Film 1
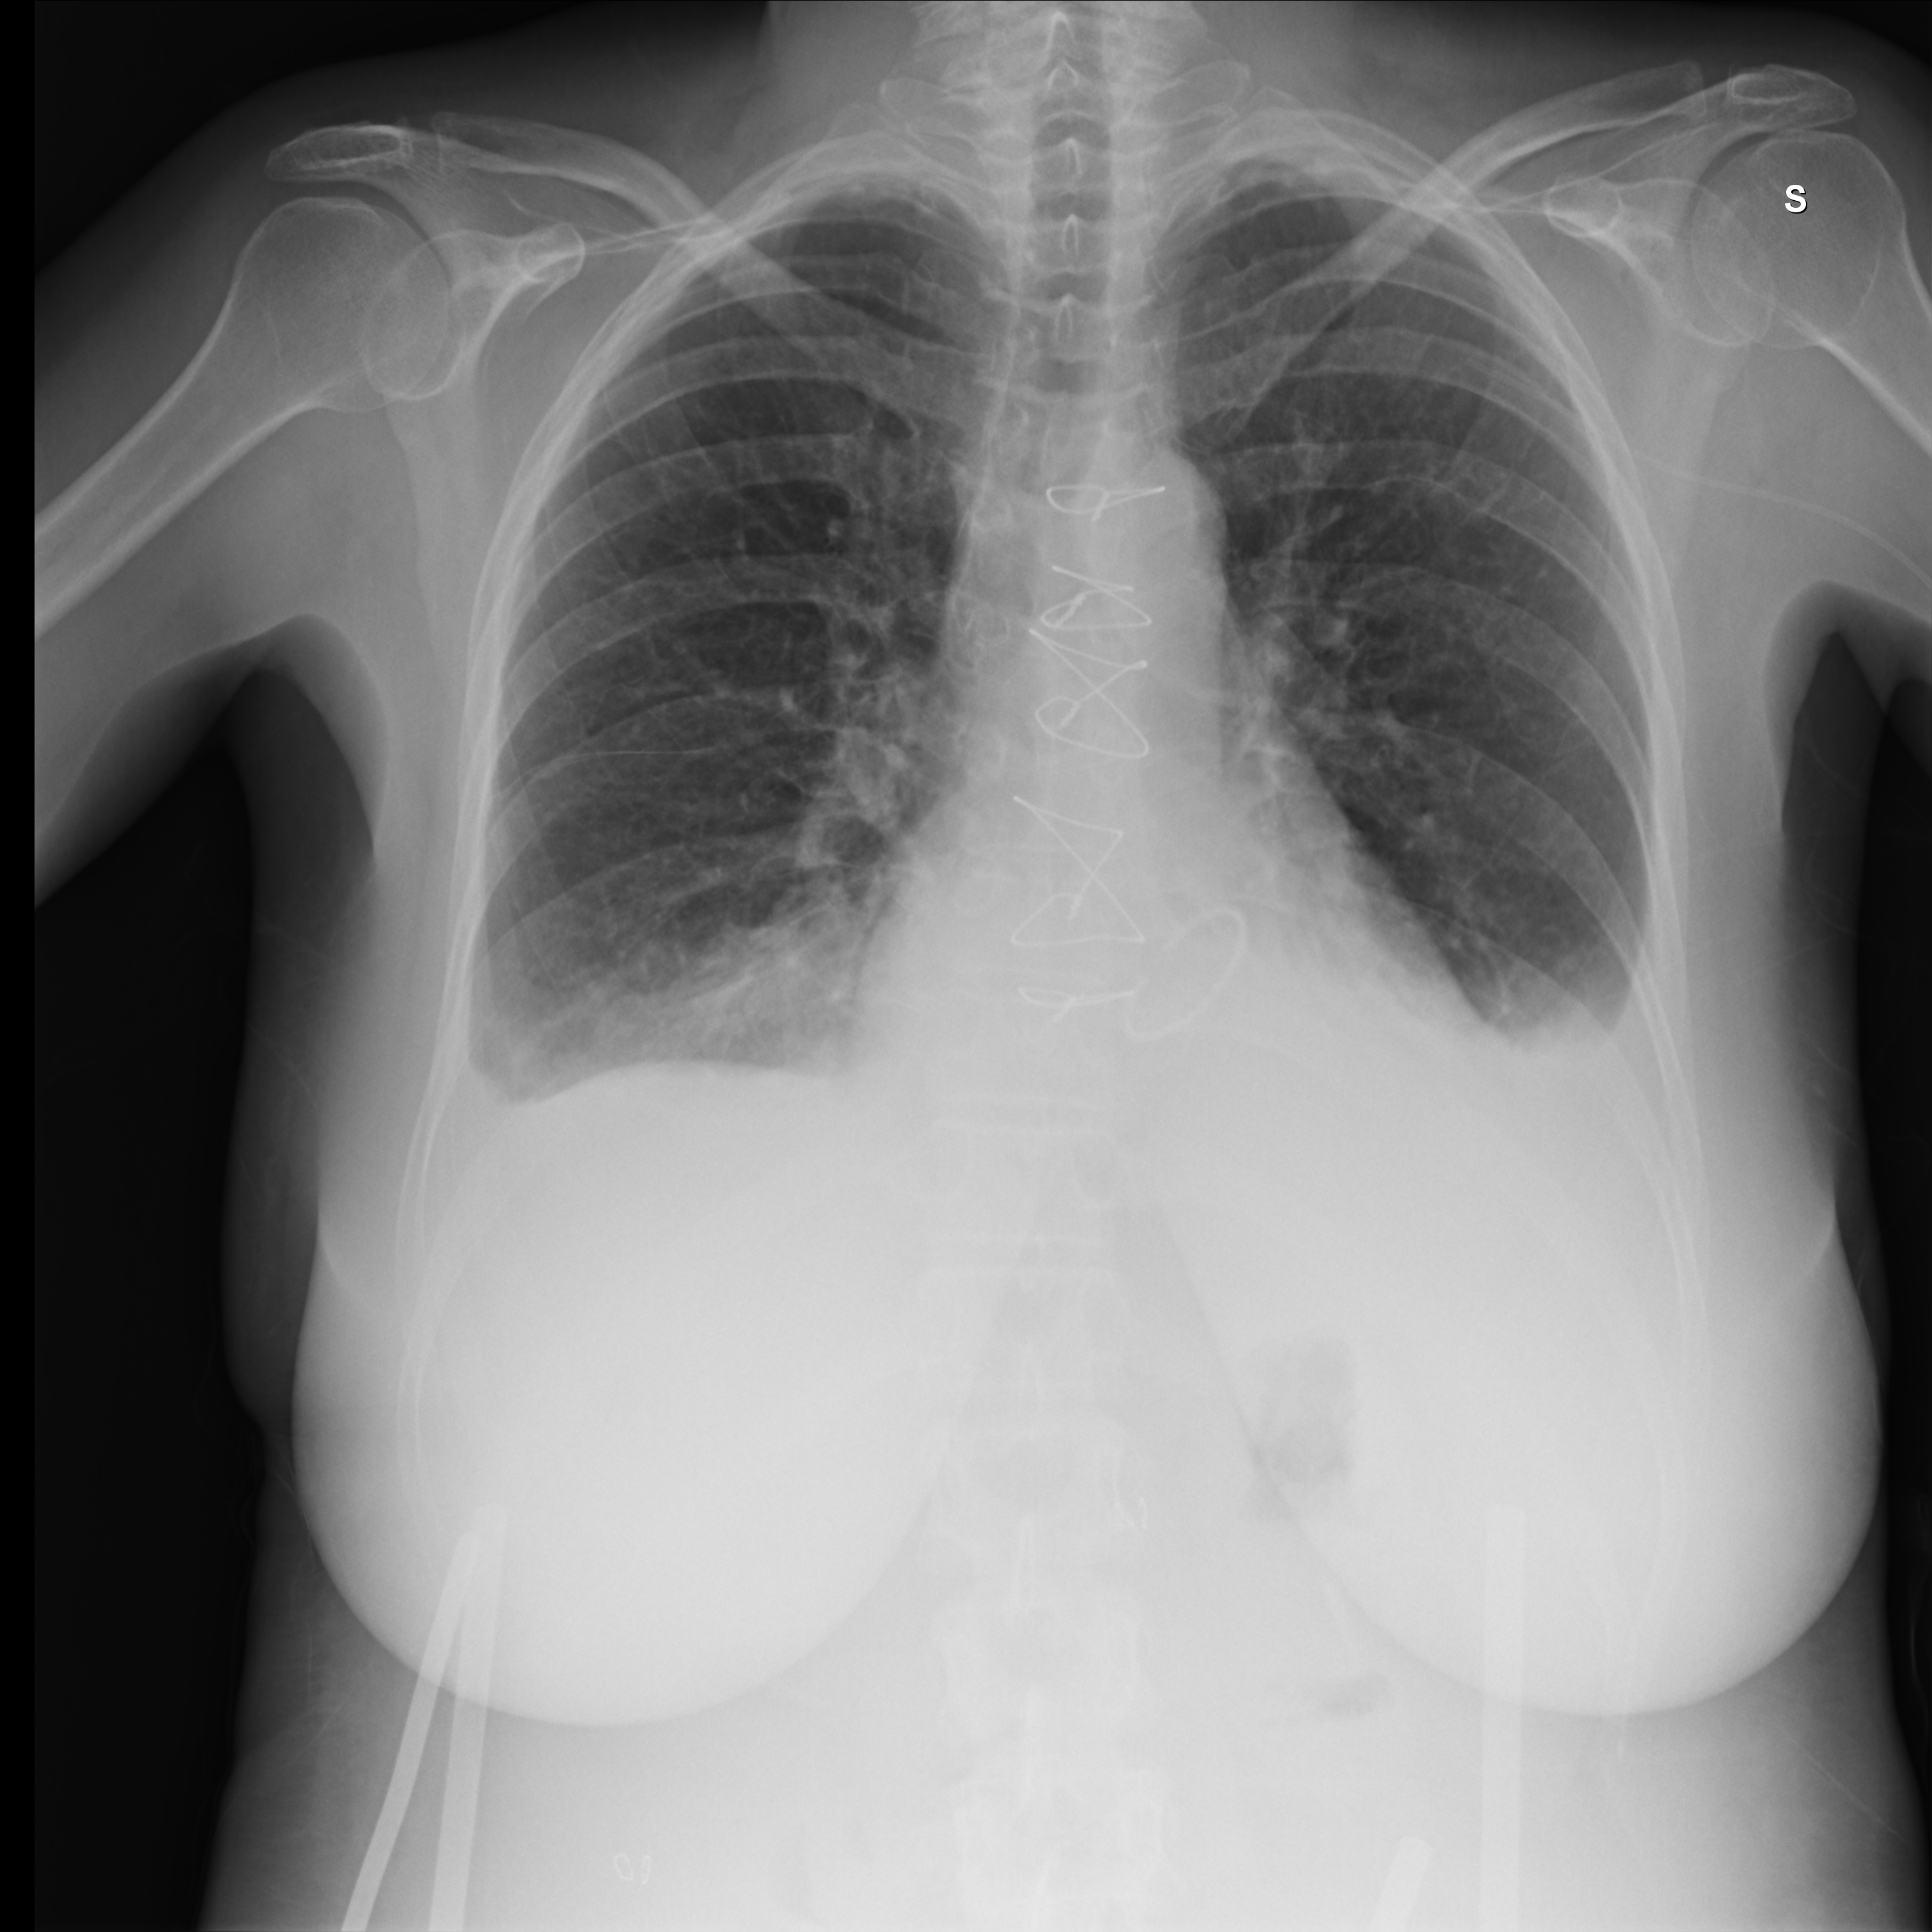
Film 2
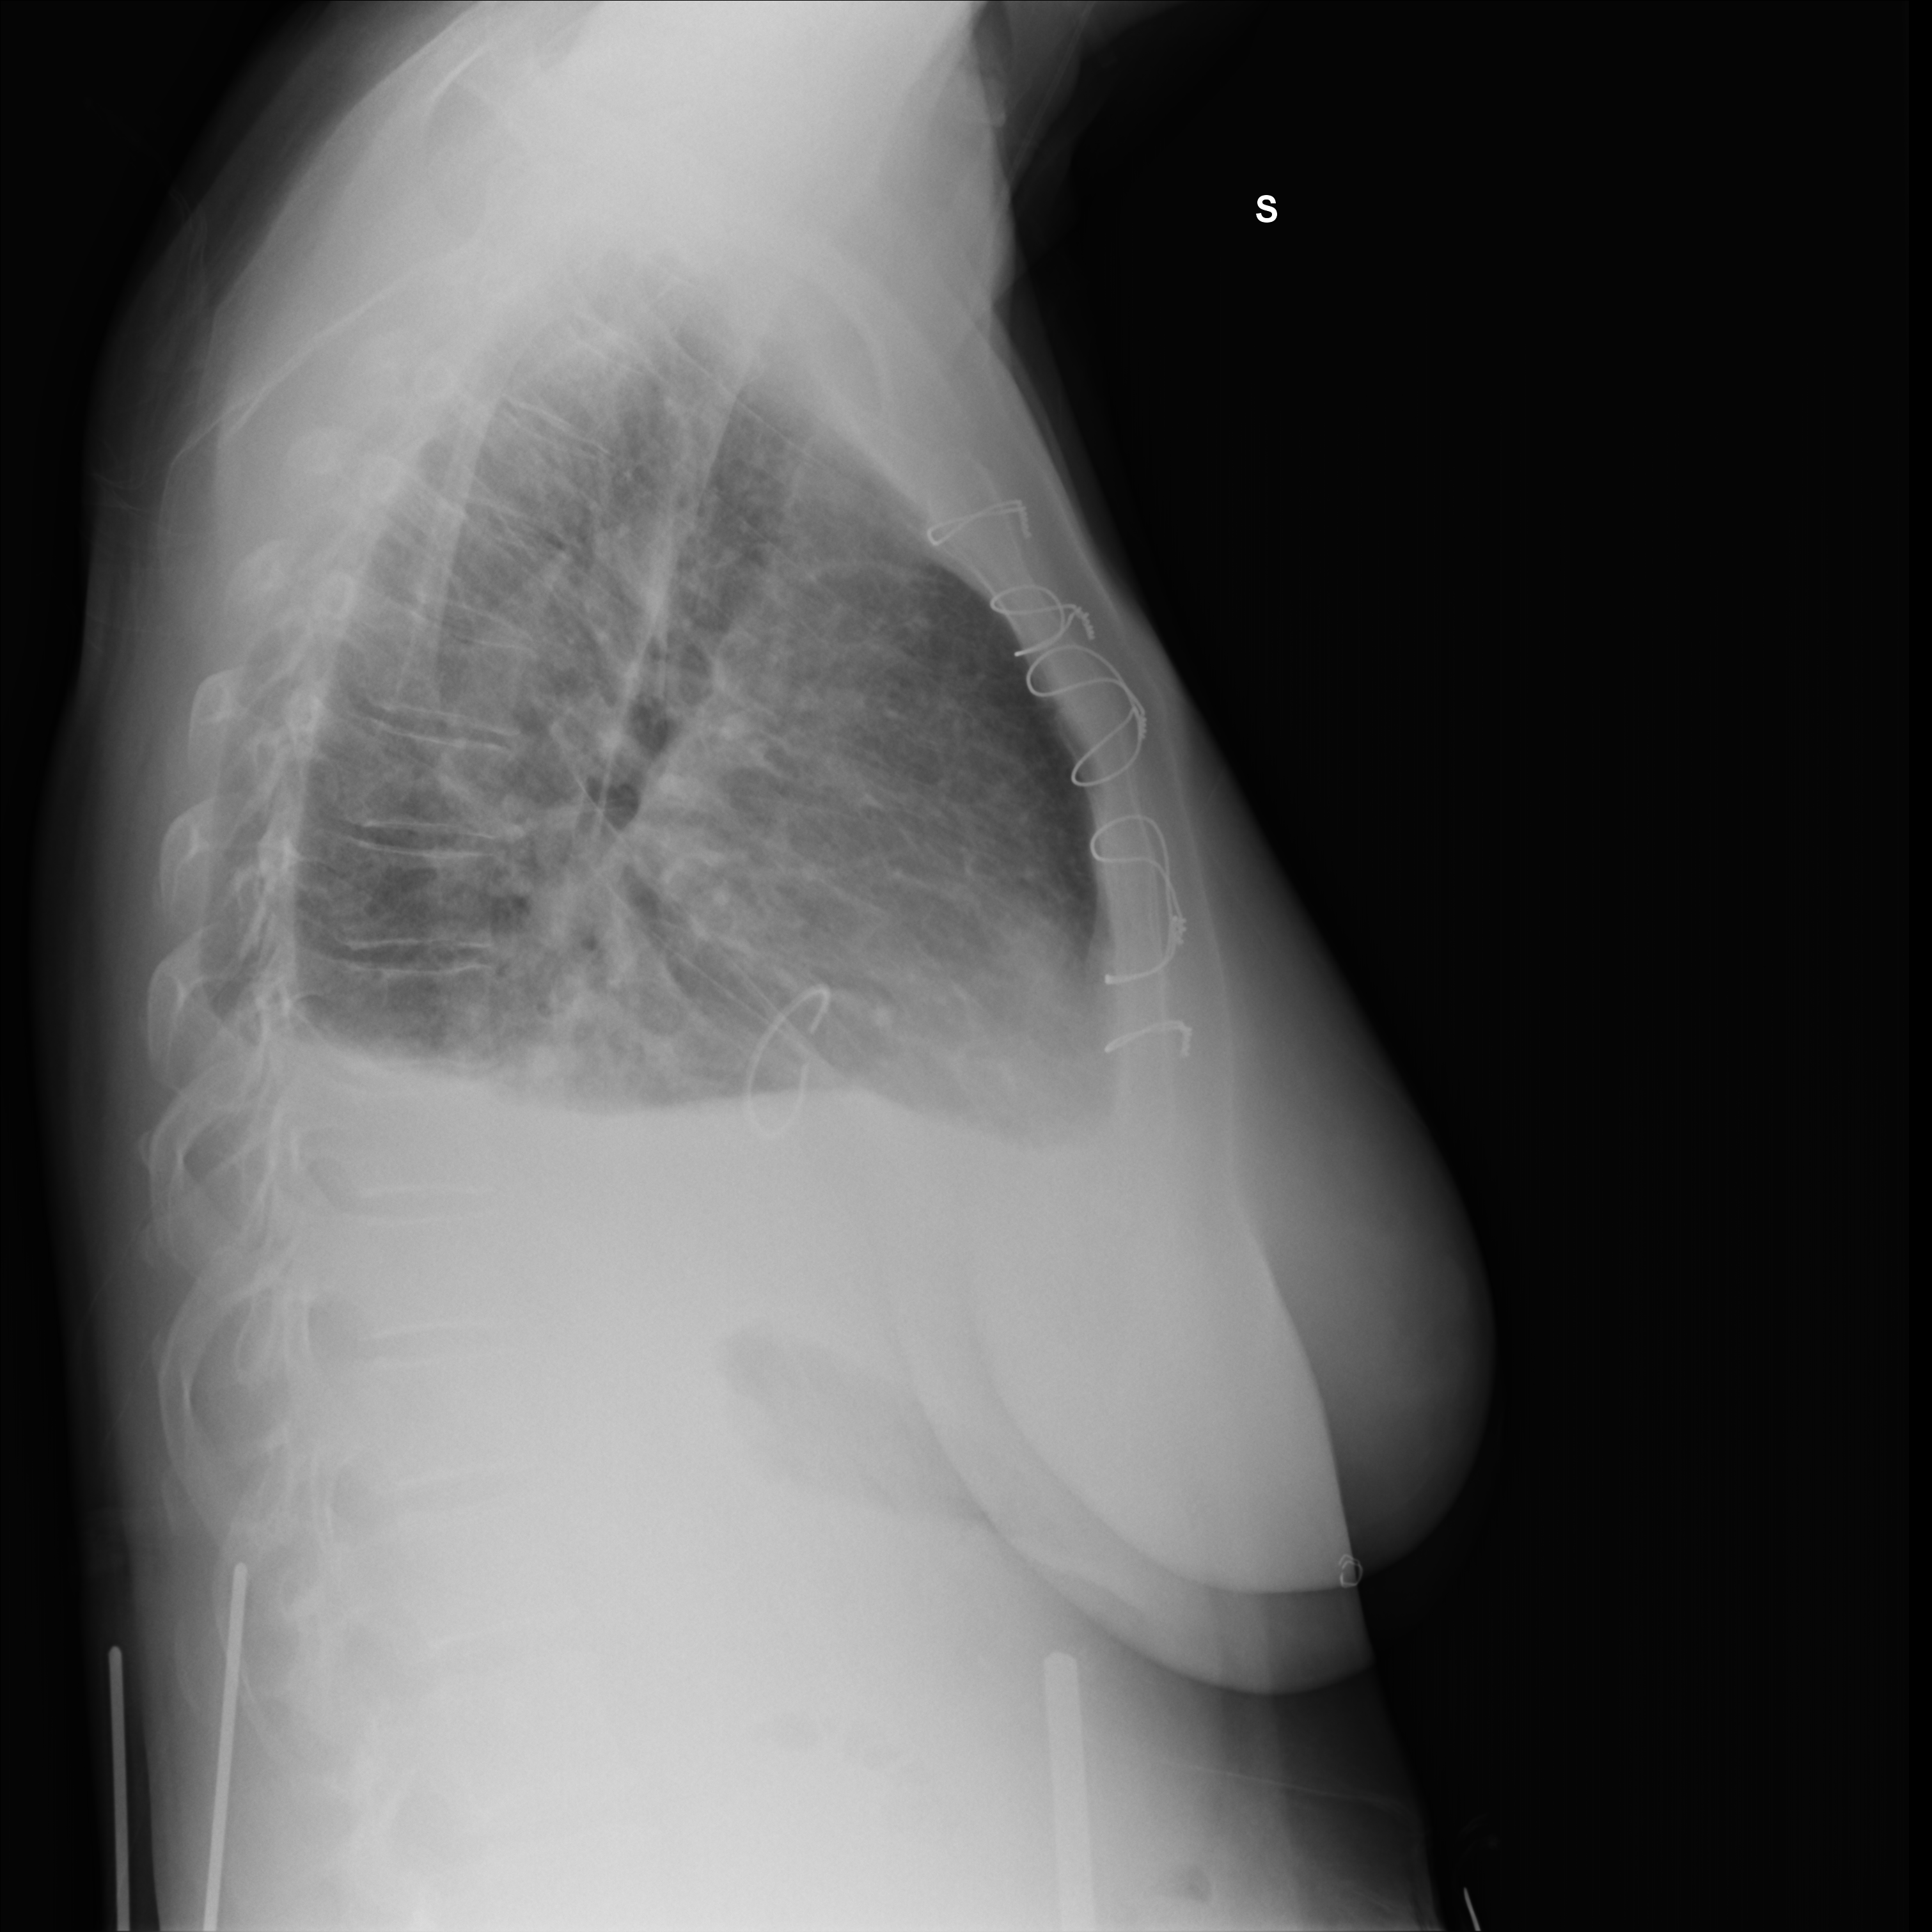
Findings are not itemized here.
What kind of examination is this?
Examination: chest radiography. Views: PA (Film 1), lateral (Film 2).
Laboratory testing of a nasopharyngeal swab was positive for SARS-CoV-2.